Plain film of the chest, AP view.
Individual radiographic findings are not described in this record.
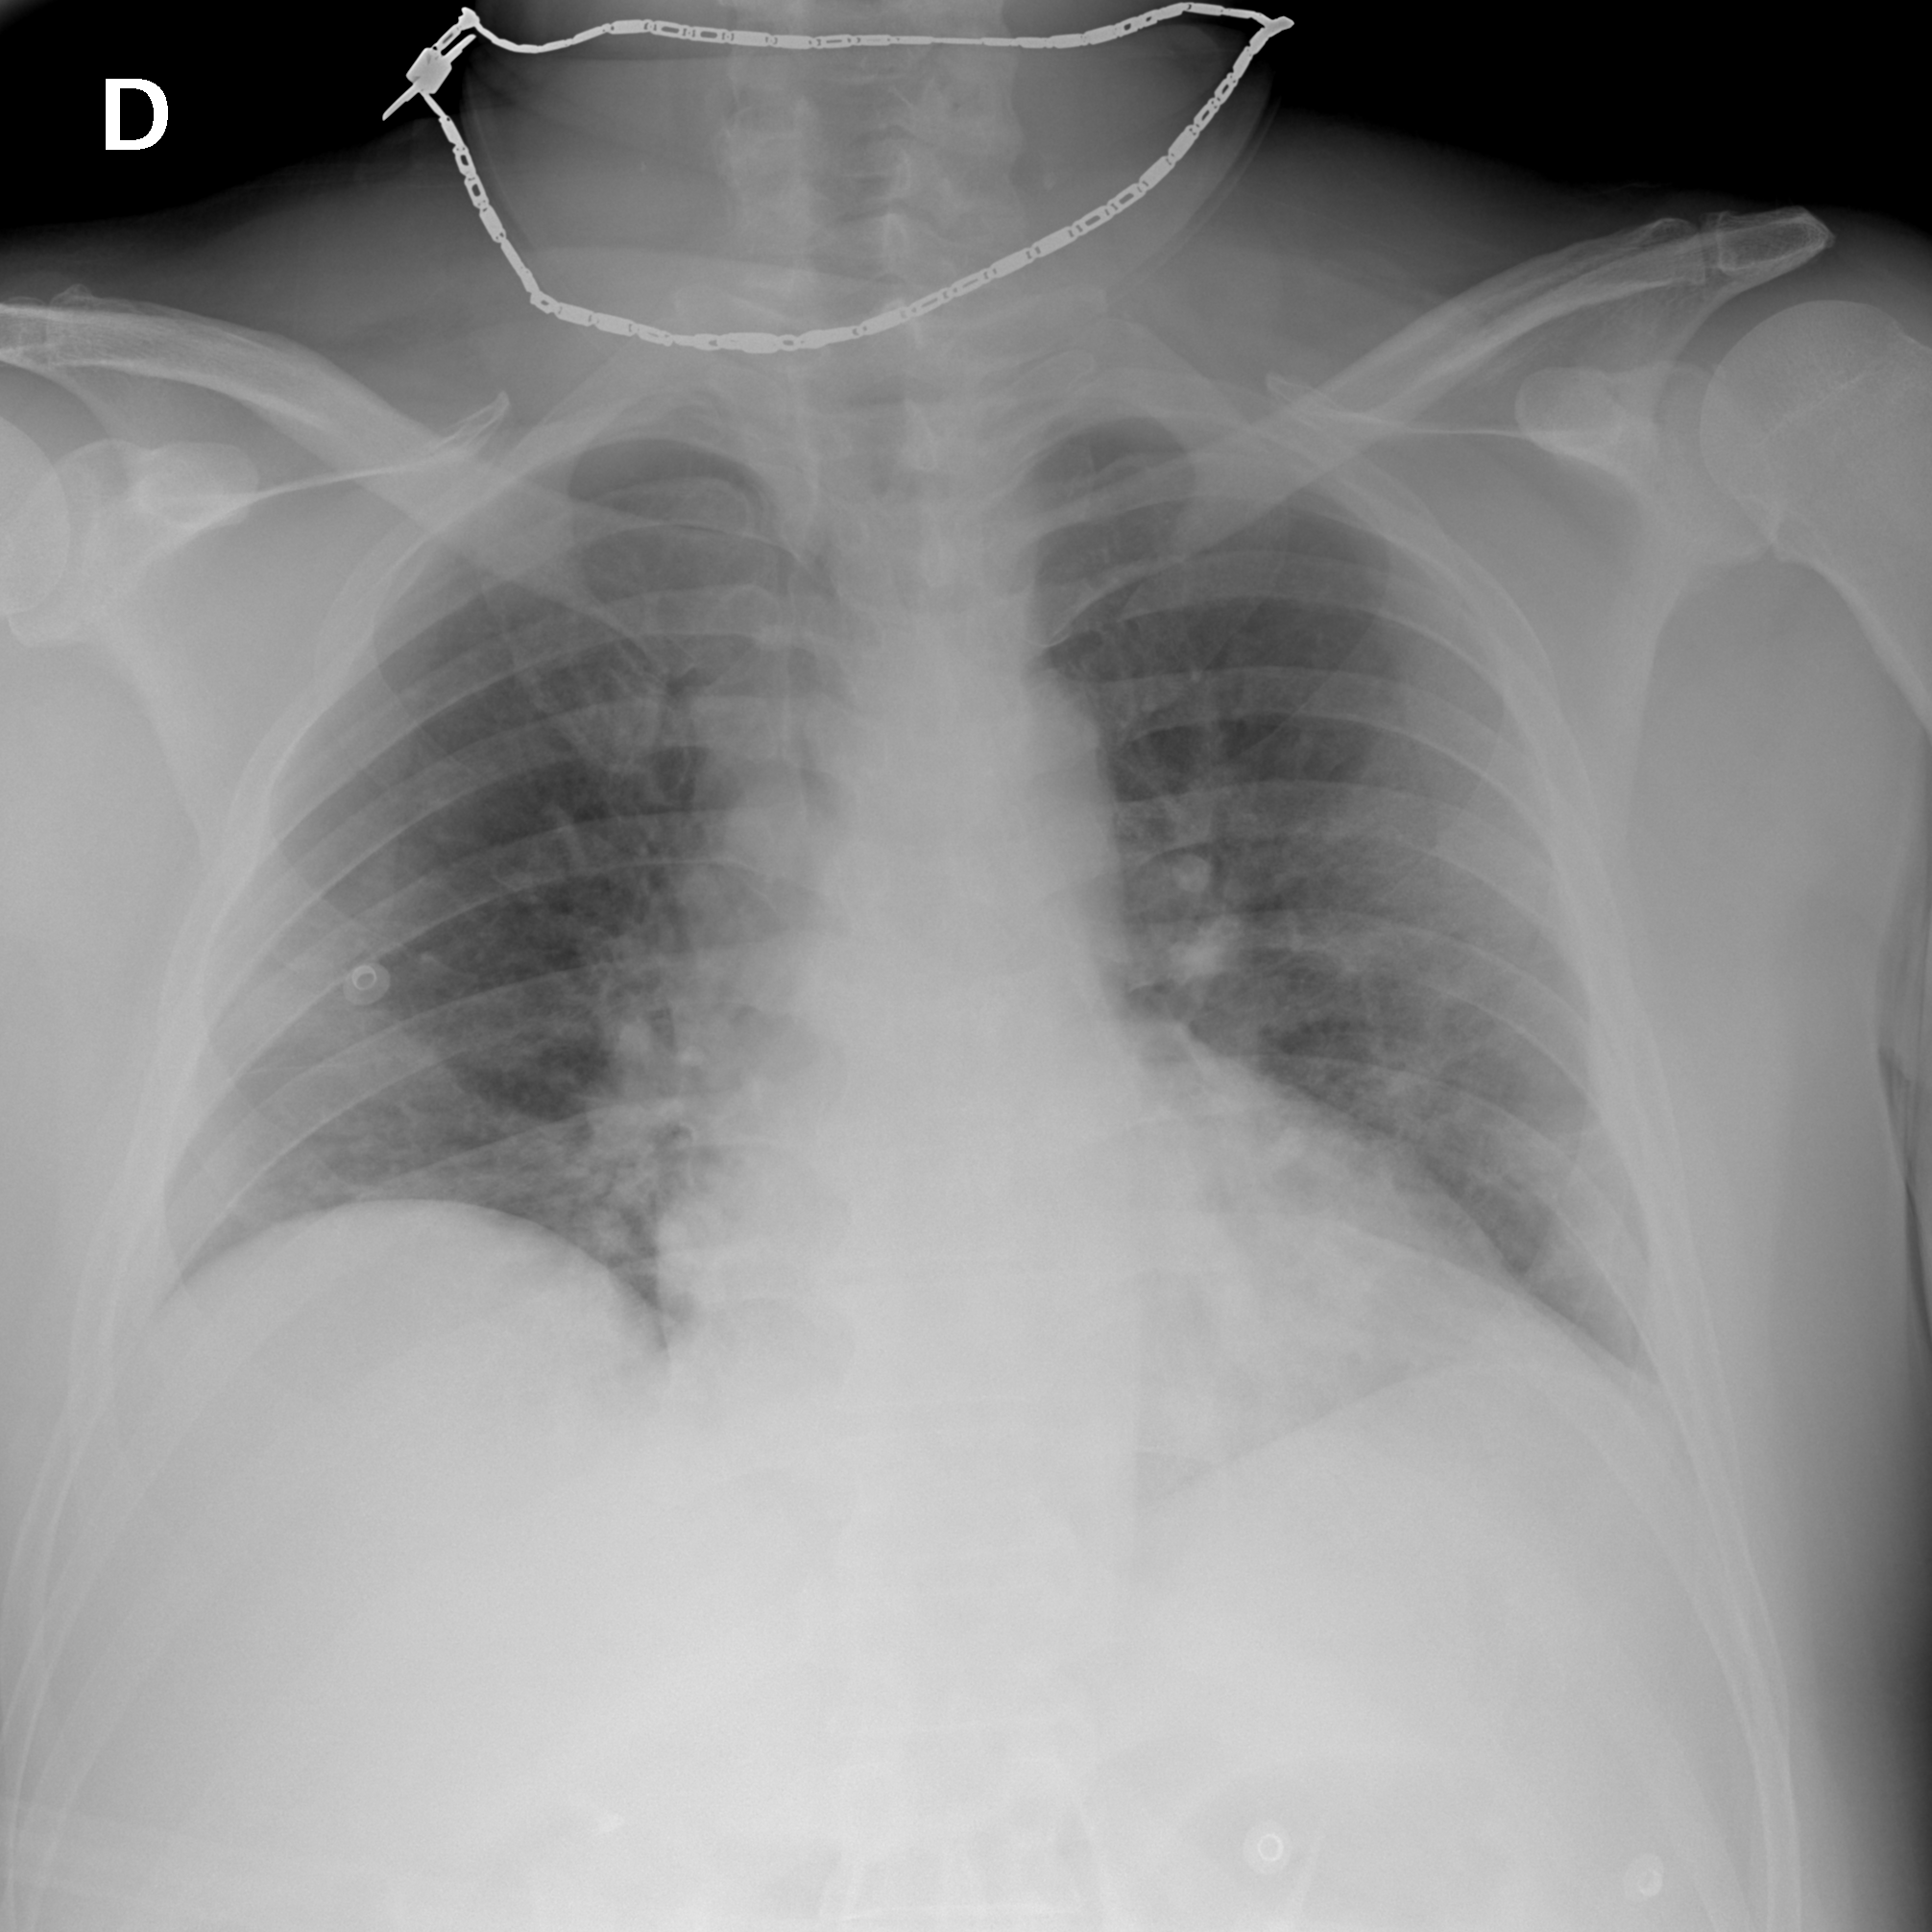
COVID-19 swab: positive